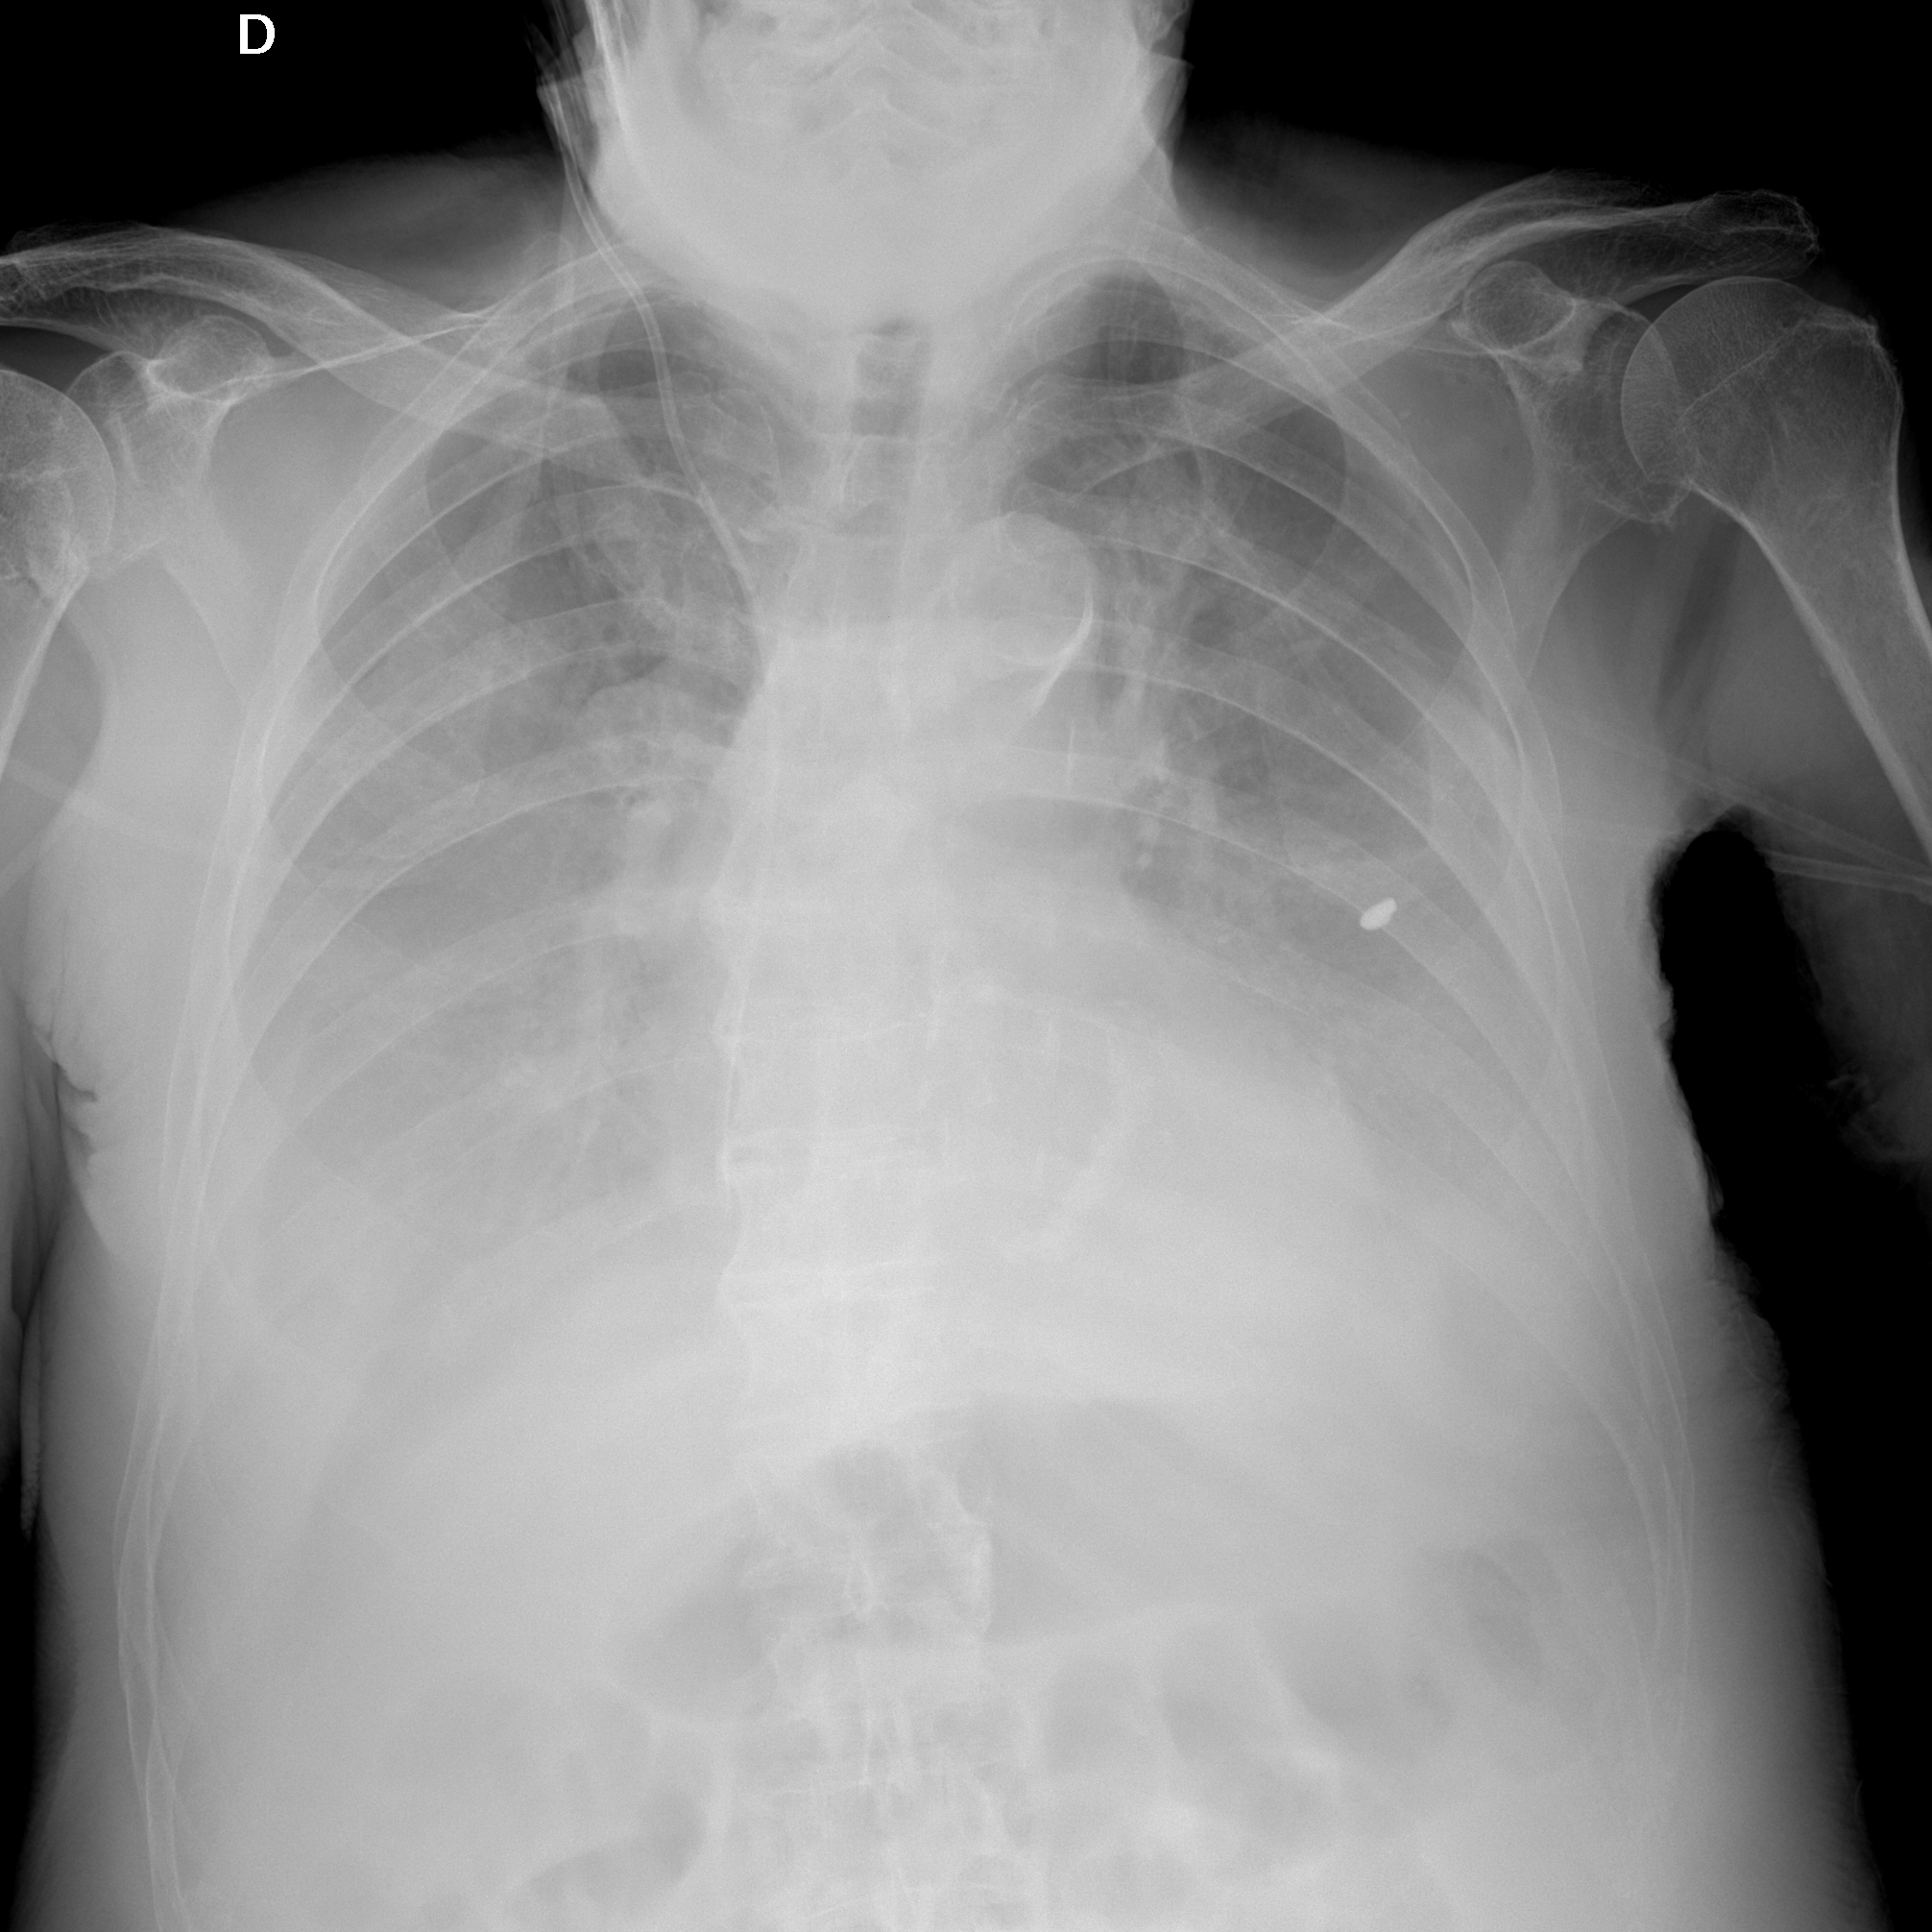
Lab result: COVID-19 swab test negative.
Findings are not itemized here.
Radiograph of the thorax, AP (anteroposterior) projection.
The examination was classed as showing a radiological finding.